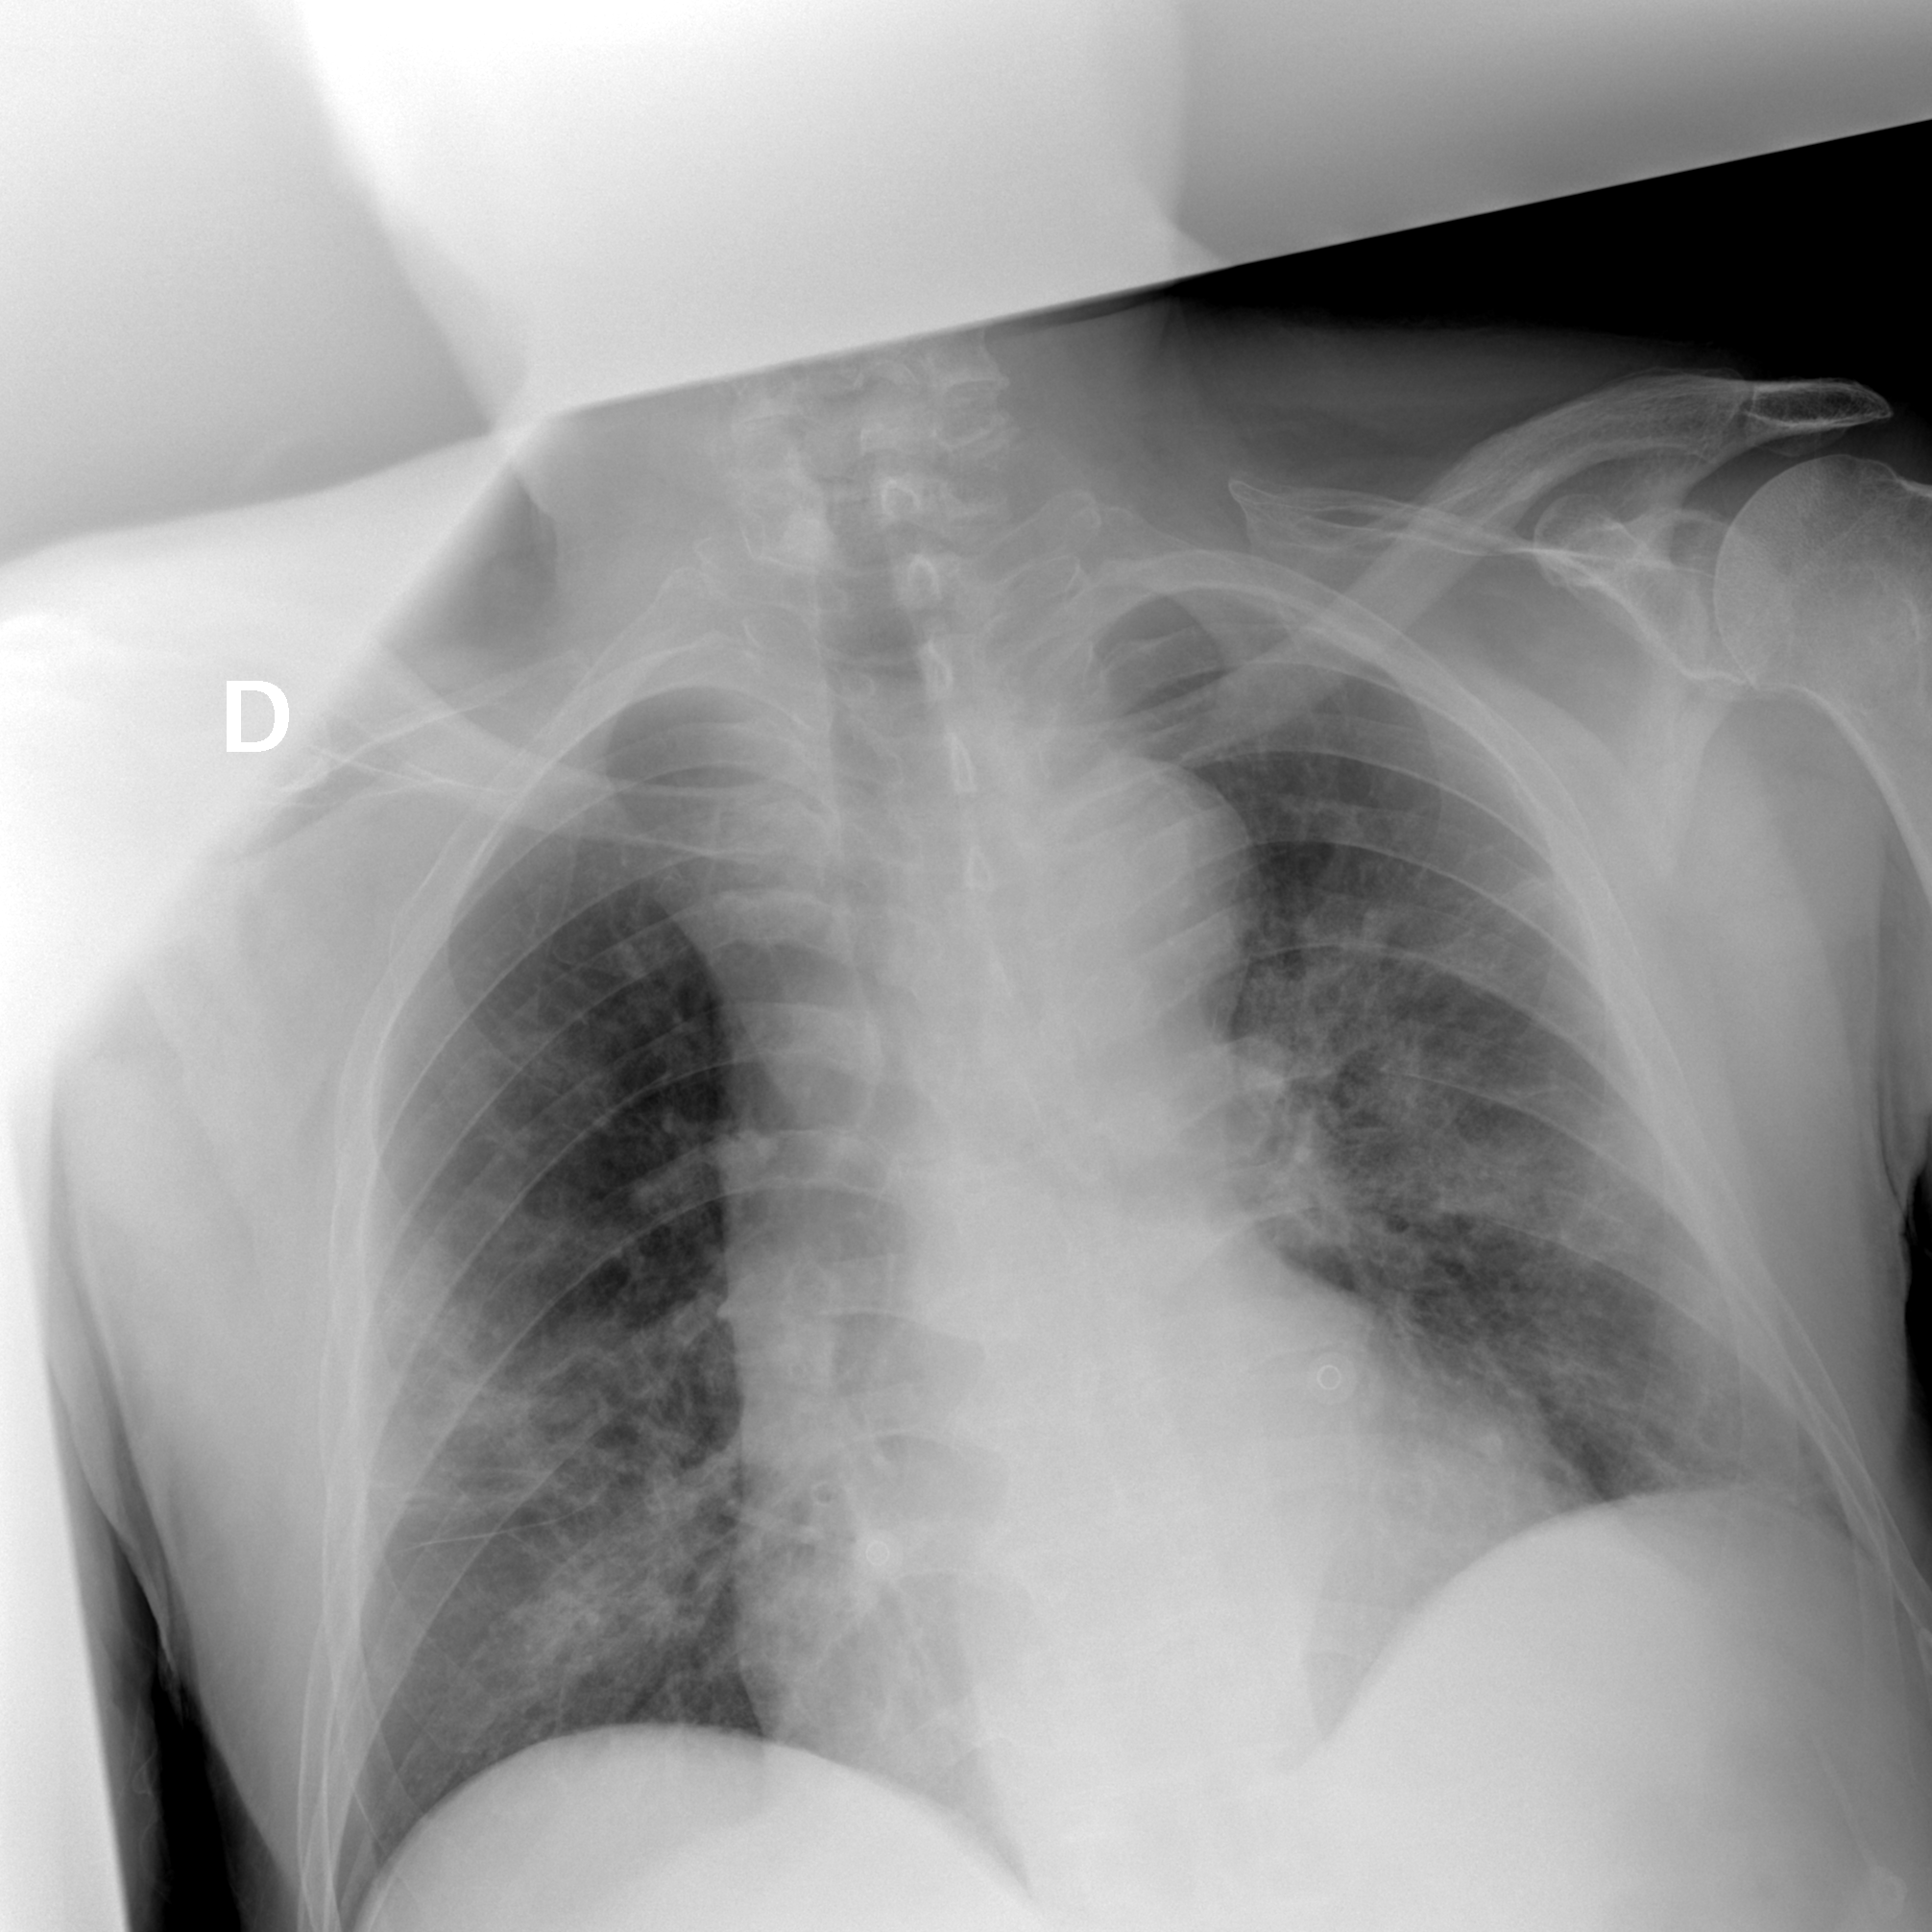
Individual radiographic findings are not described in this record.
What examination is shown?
CXR, anteroposterior (AP).
The nasopharyngeal swab was positive for SARS-CoV-2.